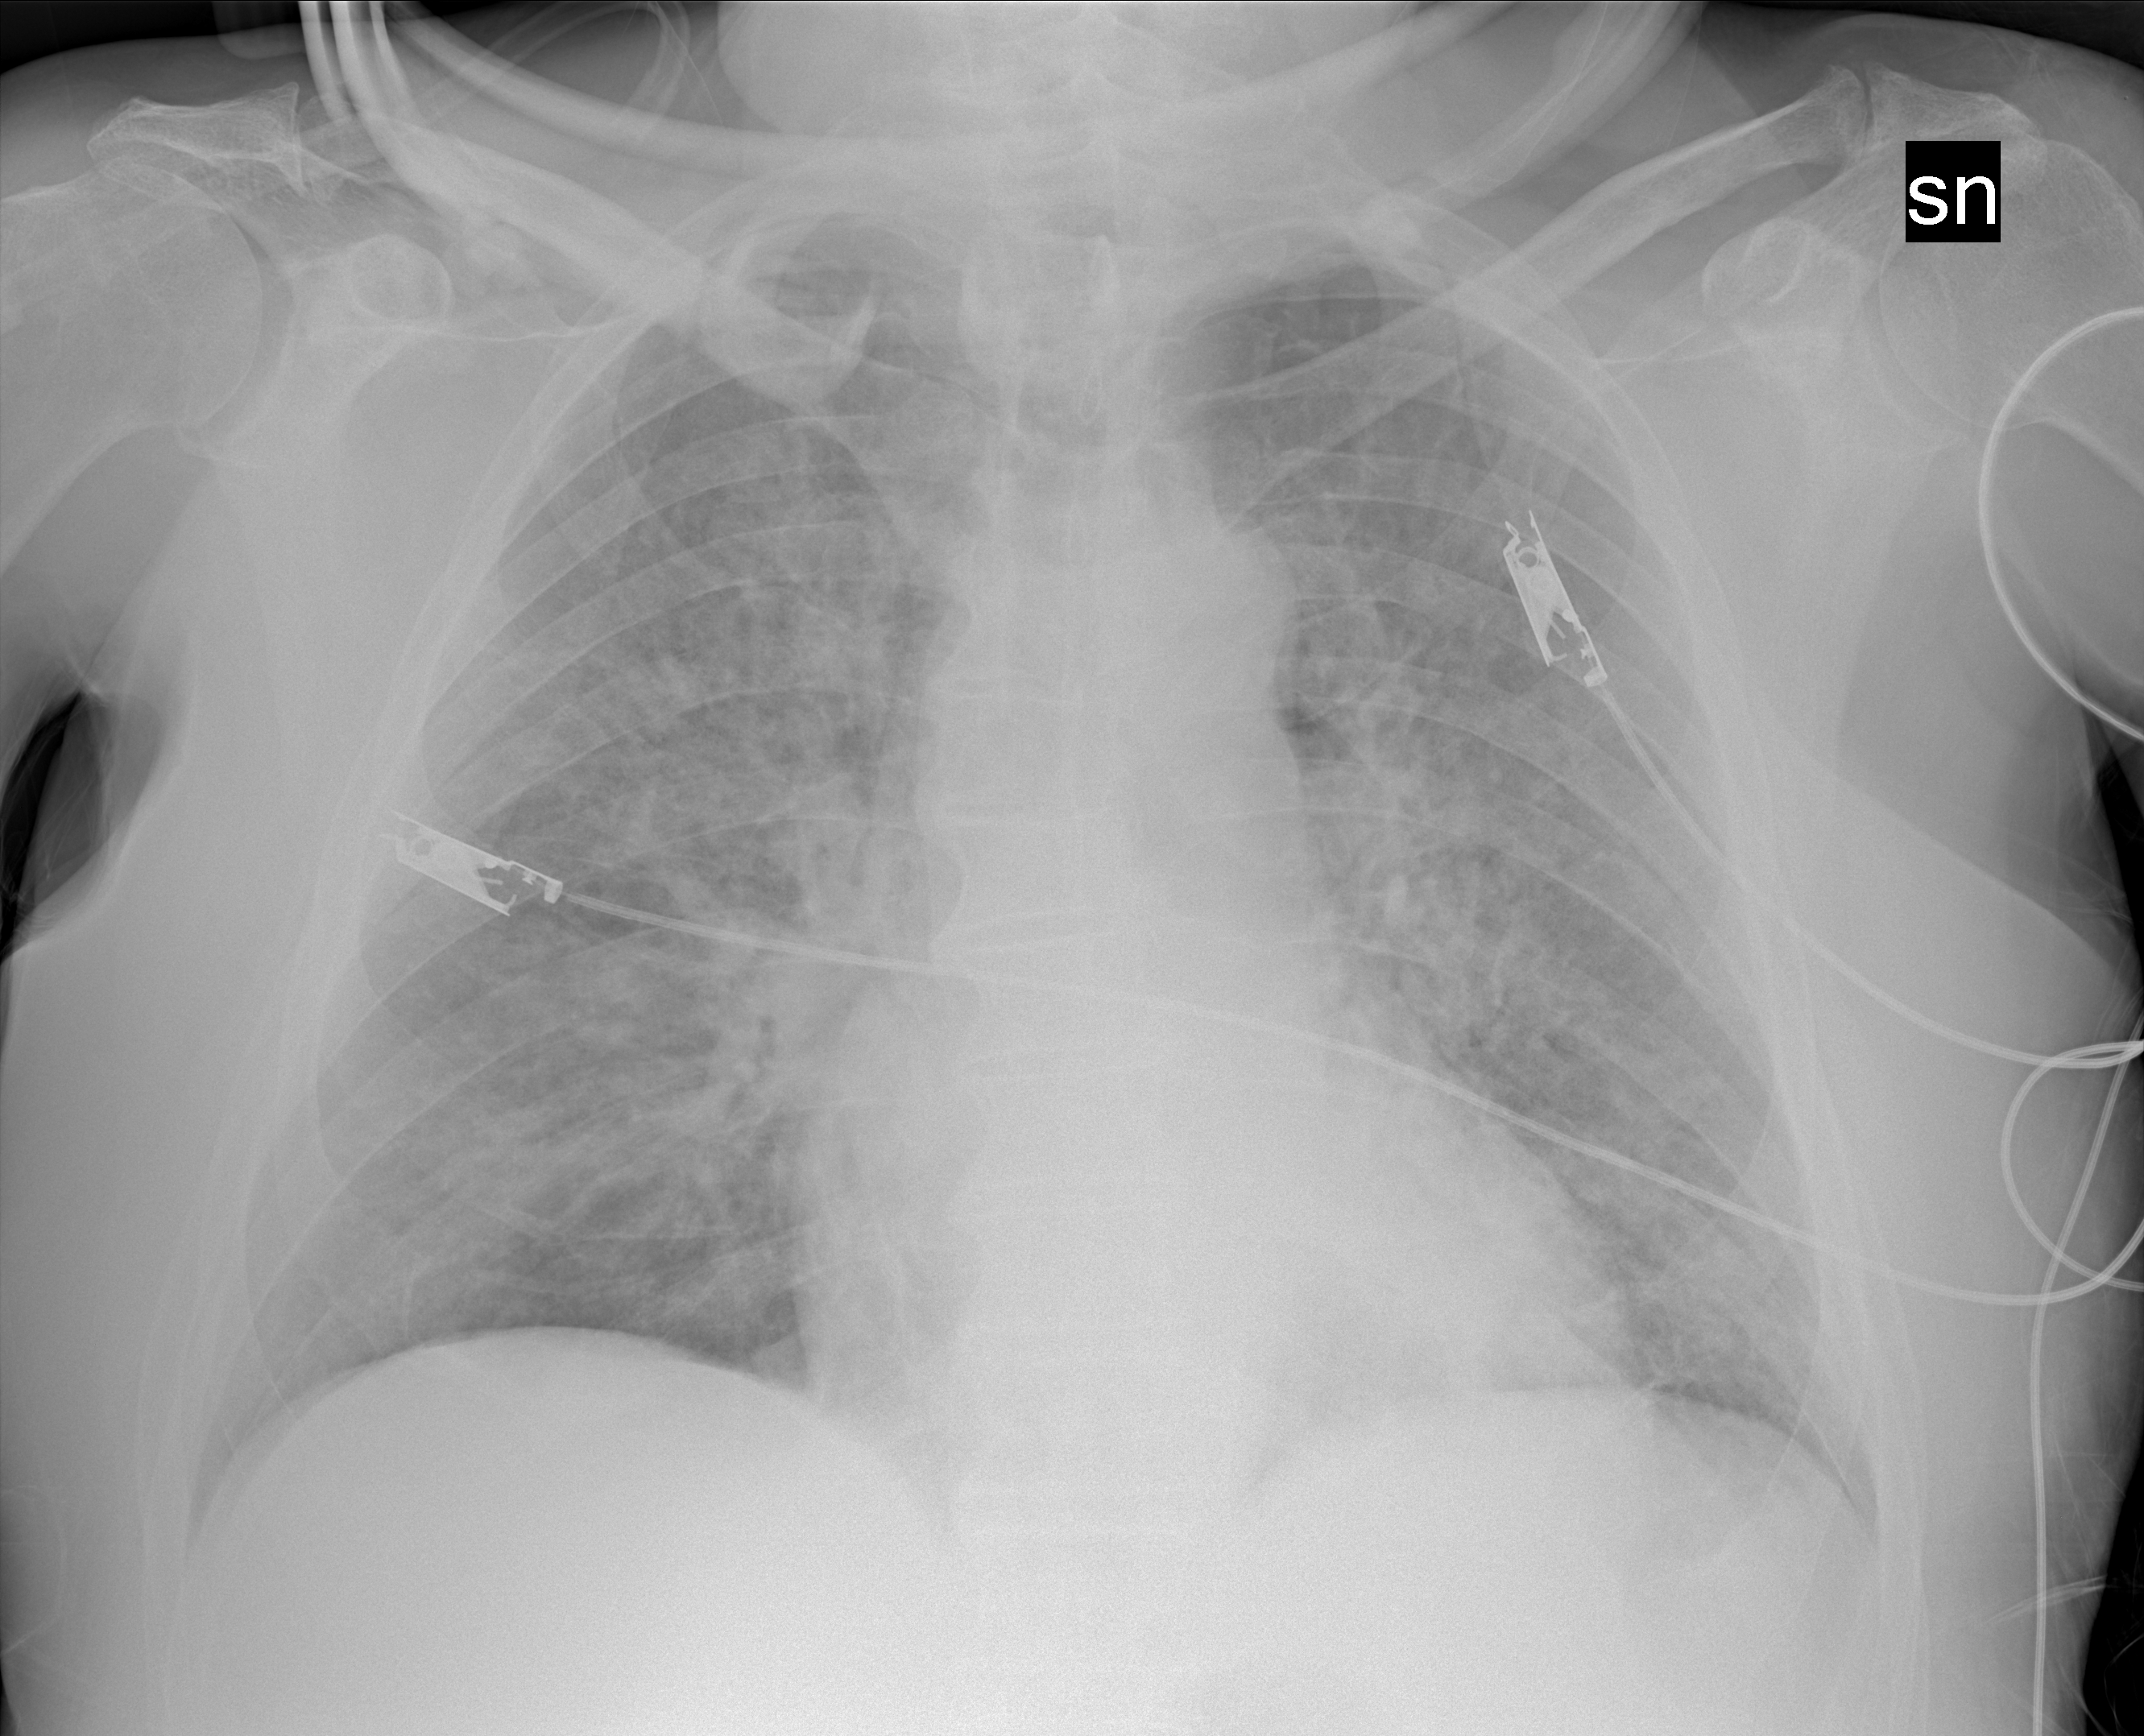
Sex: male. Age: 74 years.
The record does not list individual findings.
Chest X-ray, AP (anteroposterior) projection.
The patient's COVID-19 swab test came back positive.
On radiologist review, at least one radiological finding was present.